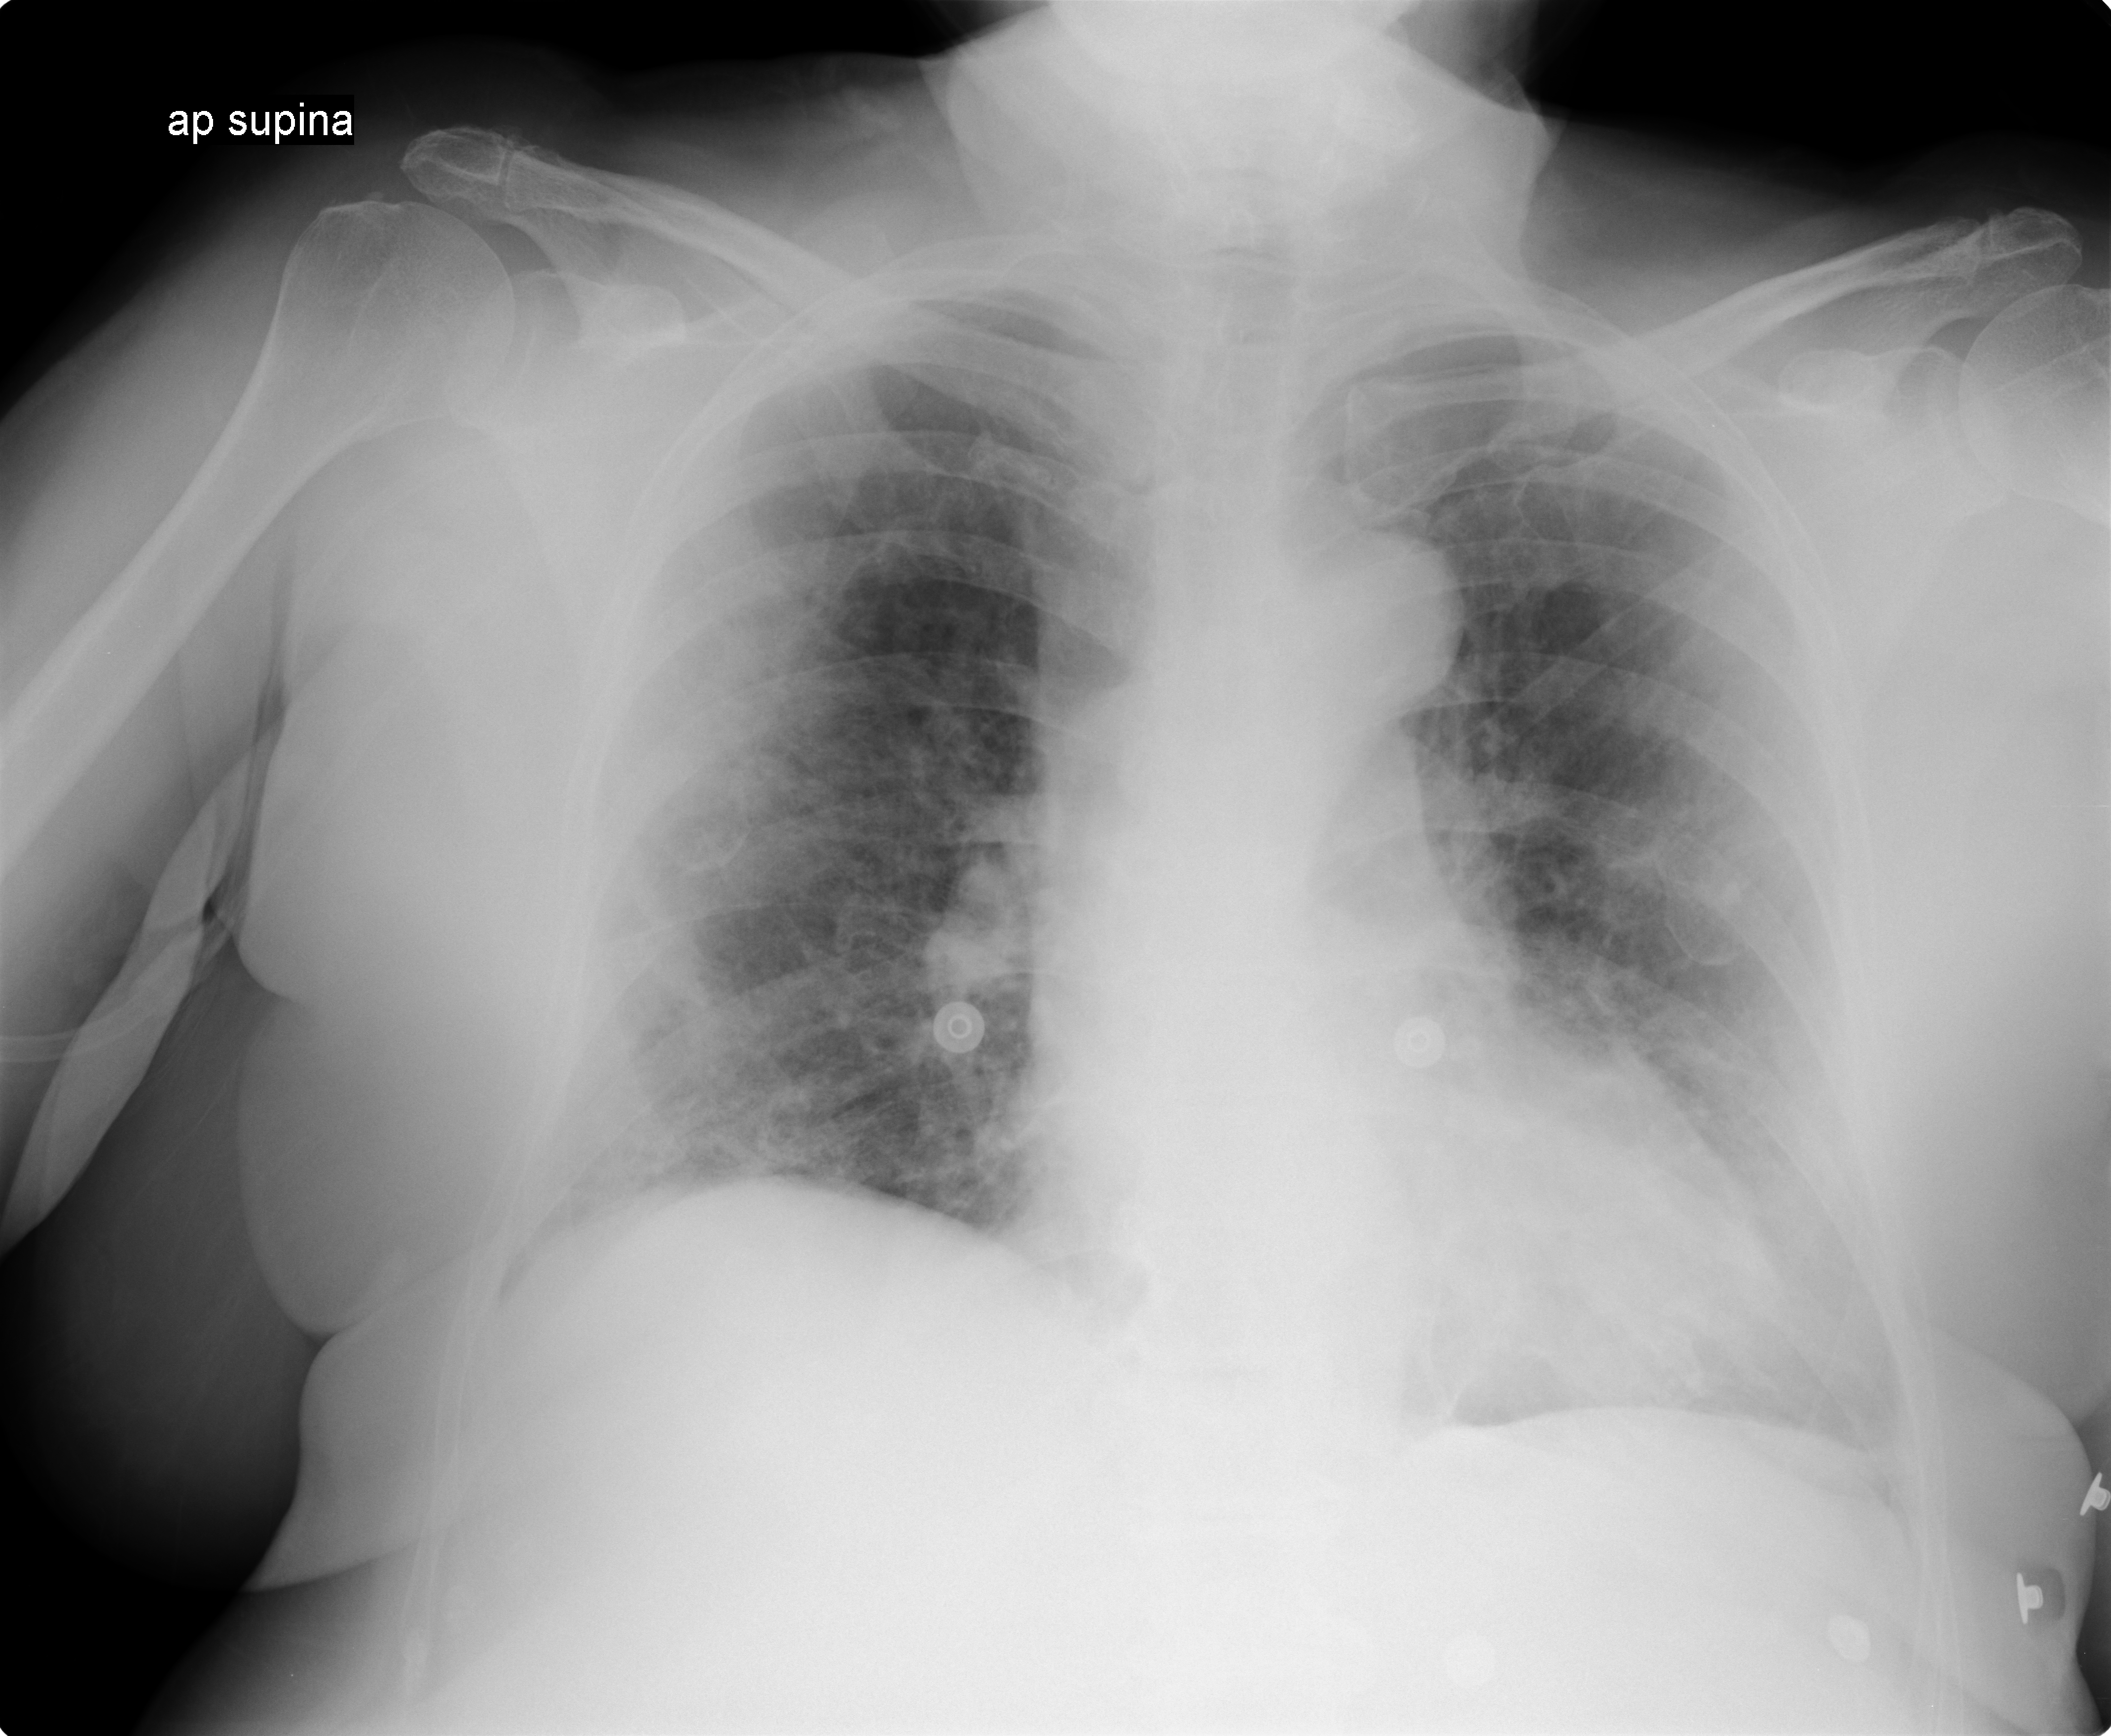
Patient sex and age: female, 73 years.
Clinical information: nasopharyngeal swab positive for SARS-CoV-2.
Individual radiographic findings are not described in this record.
Radiograph of the thorax.
The examination was labelled abnormal by radiologists.